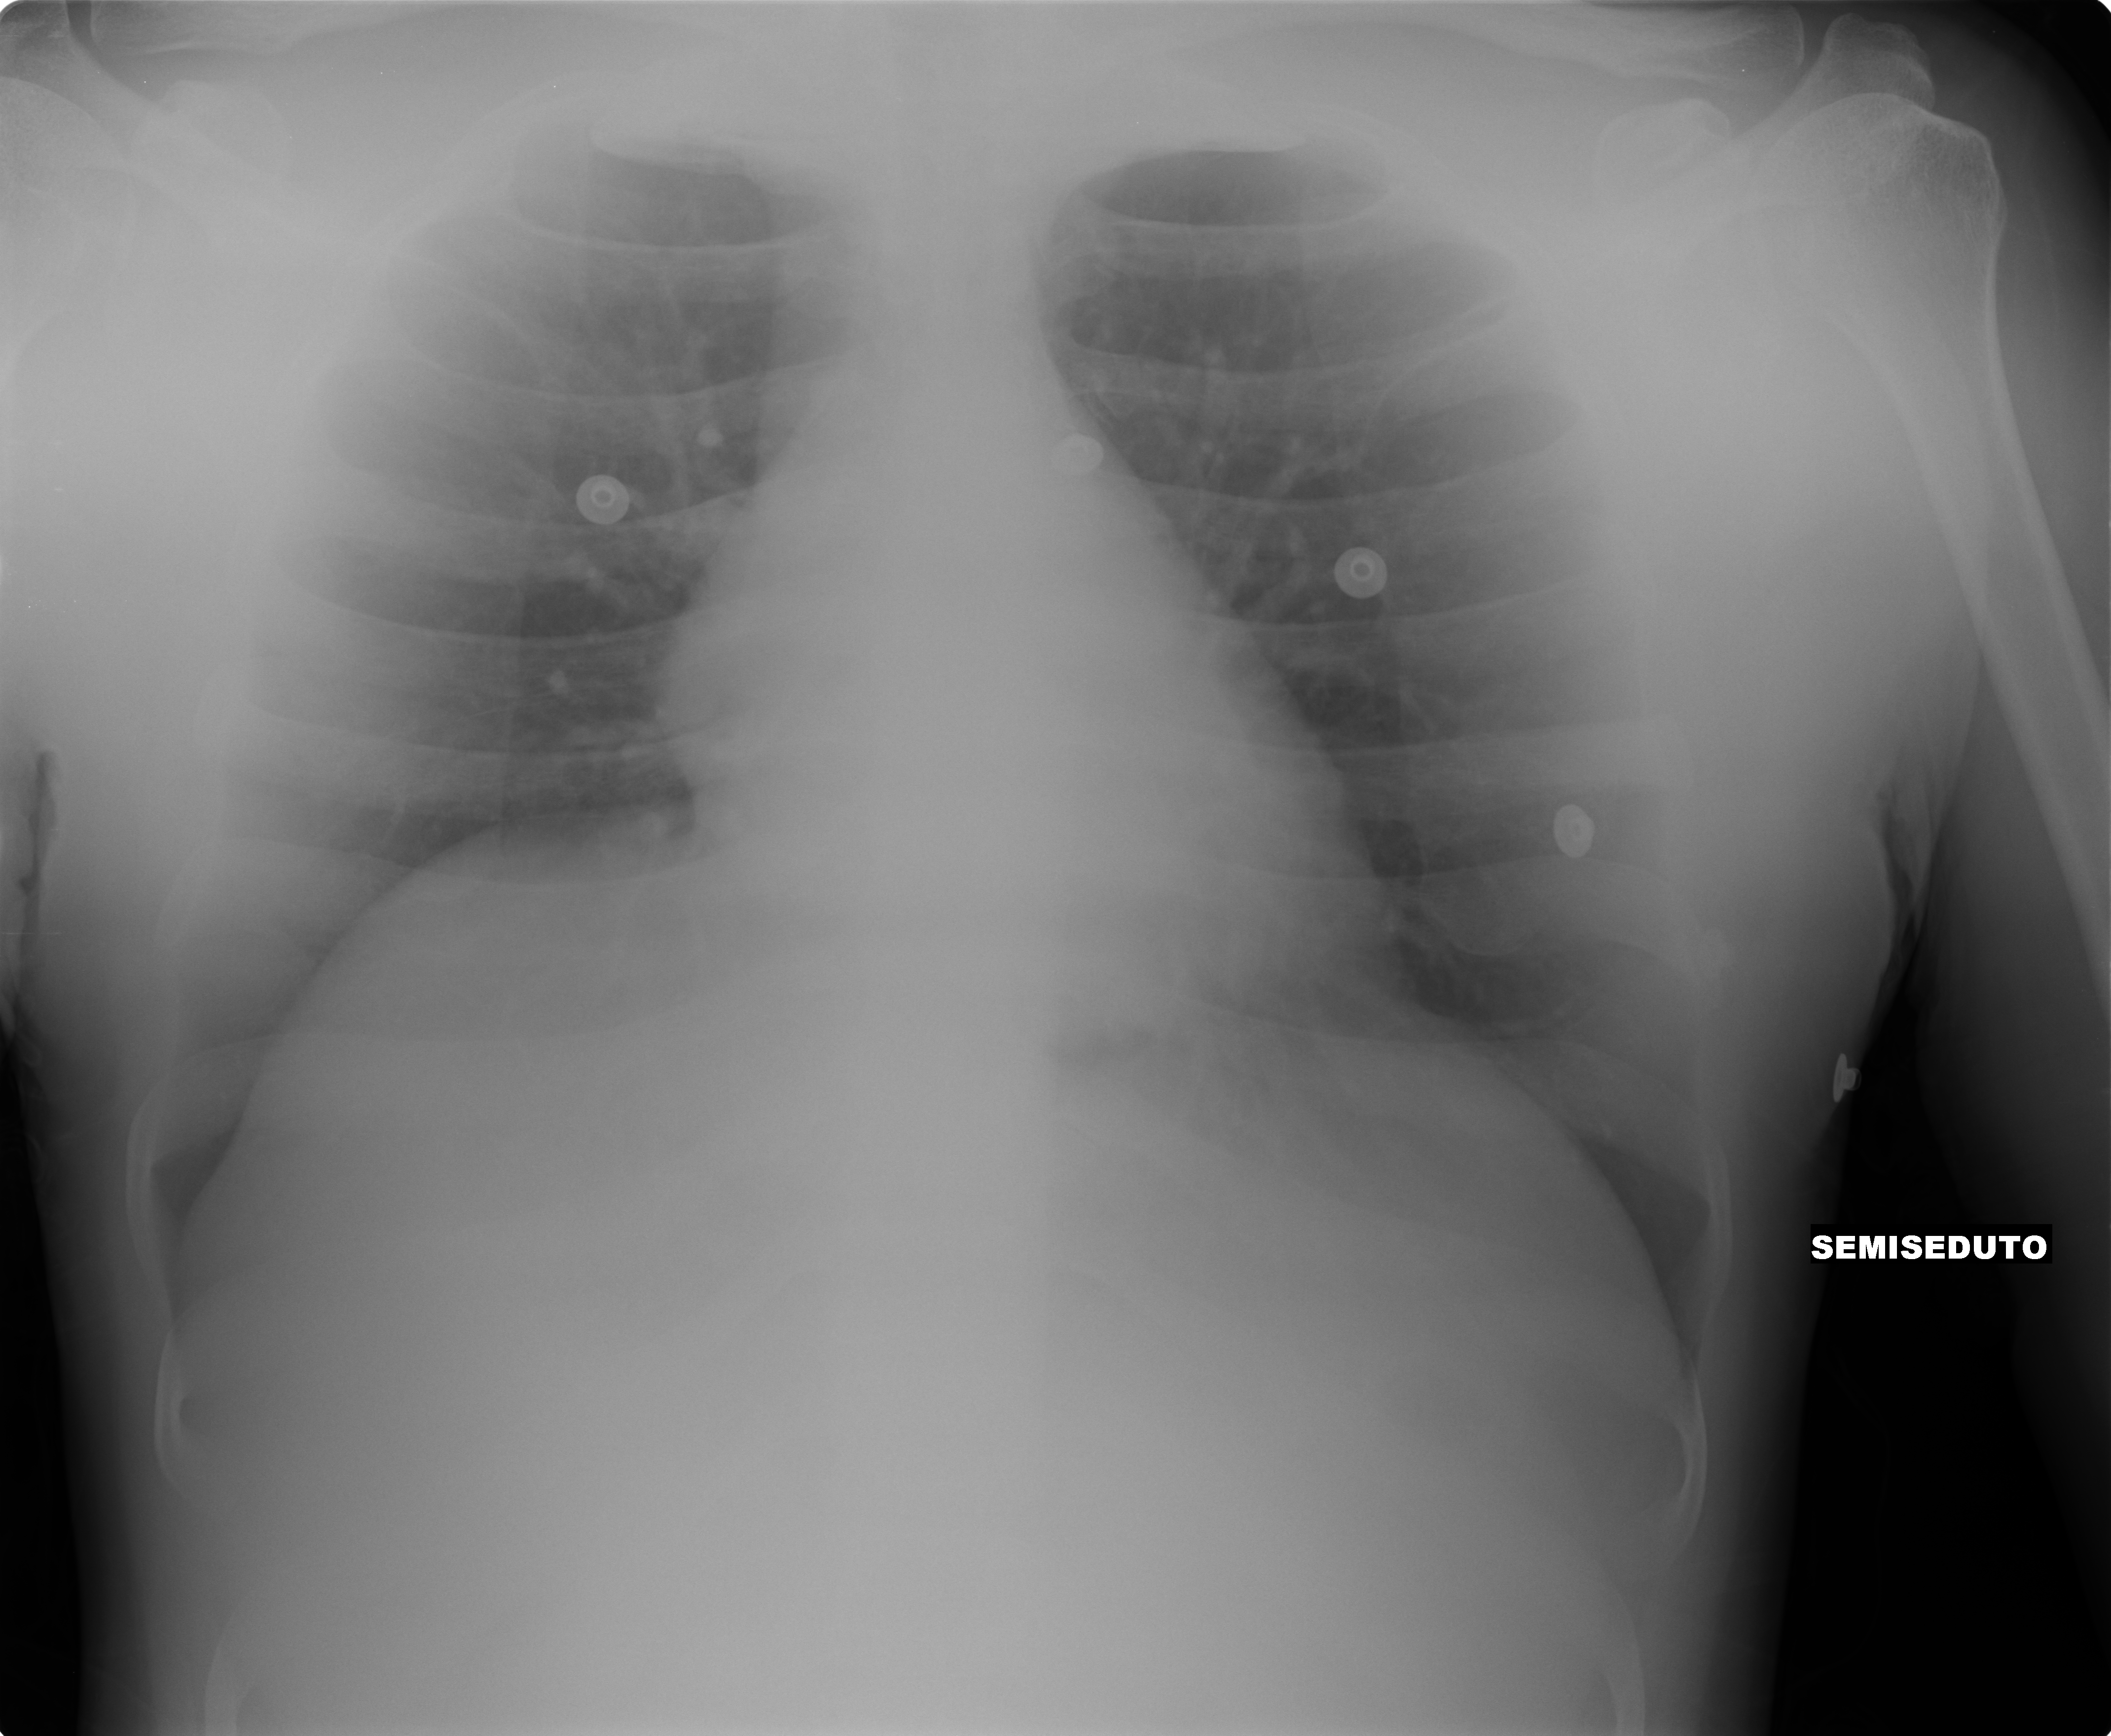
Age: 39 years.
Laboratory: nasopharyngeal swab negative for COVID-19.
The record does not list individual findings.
Examination: chest X-ray
Sex: male
Radiologist review: no apparent lung pathology